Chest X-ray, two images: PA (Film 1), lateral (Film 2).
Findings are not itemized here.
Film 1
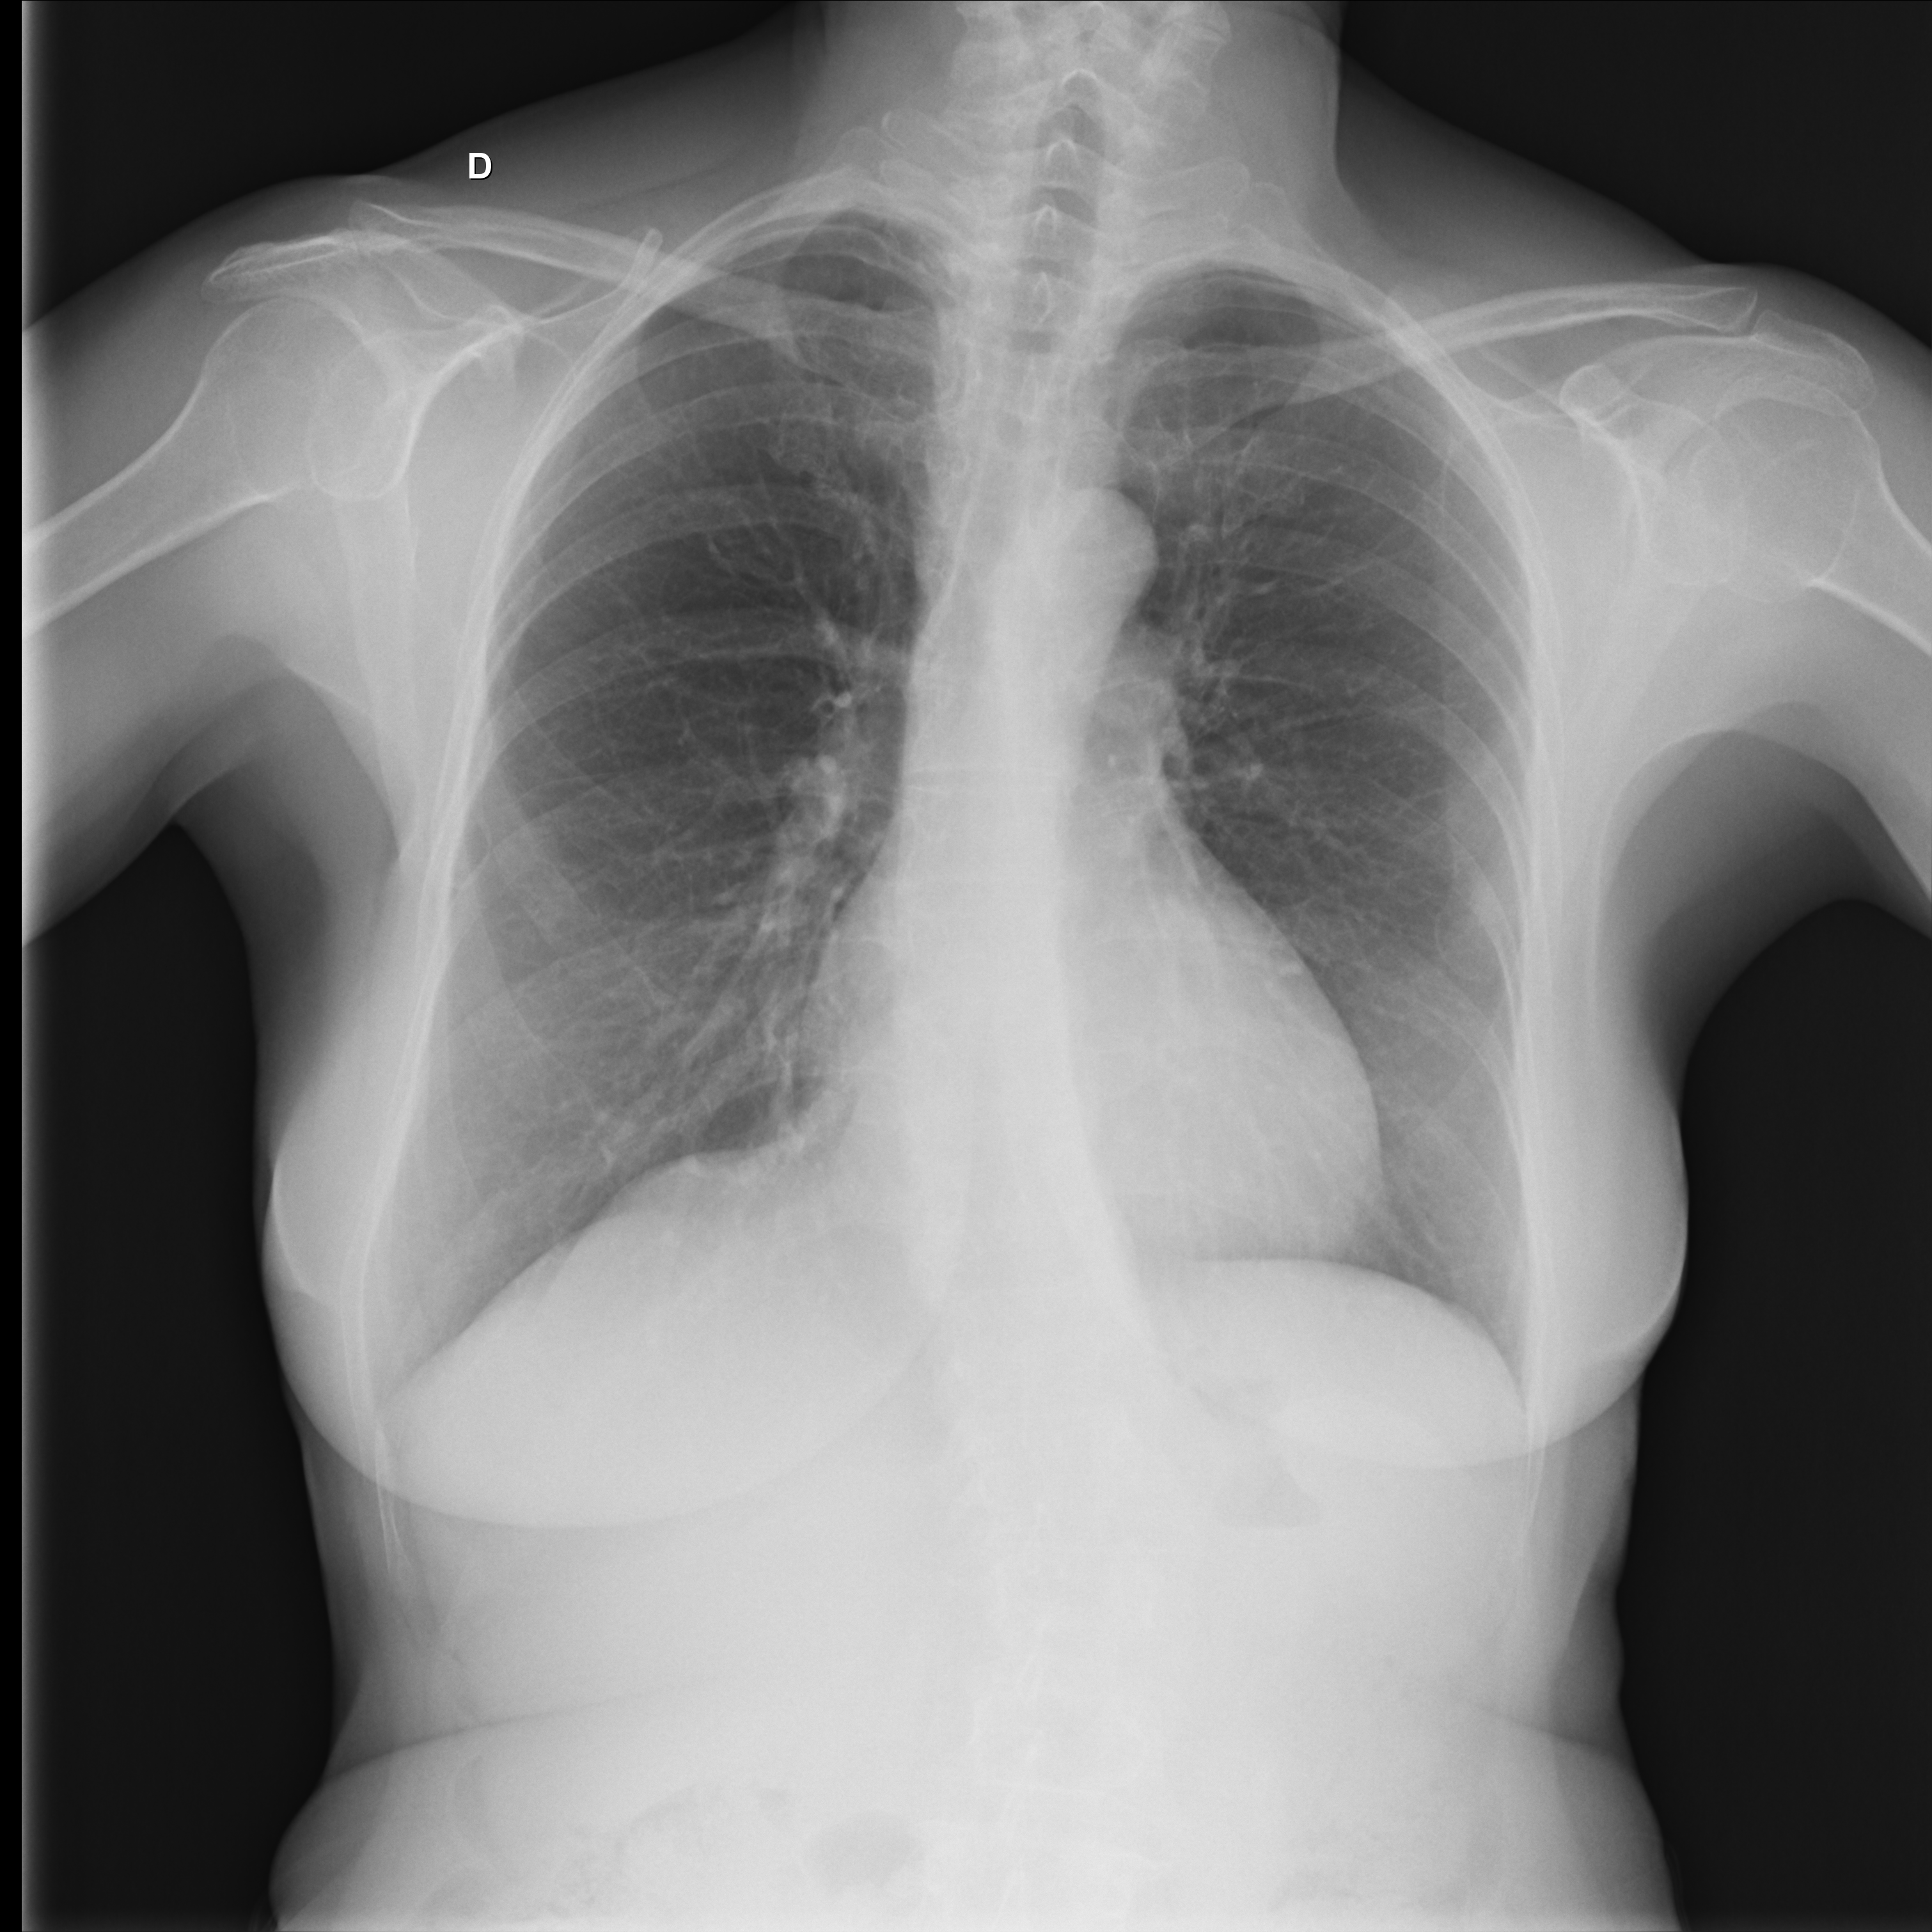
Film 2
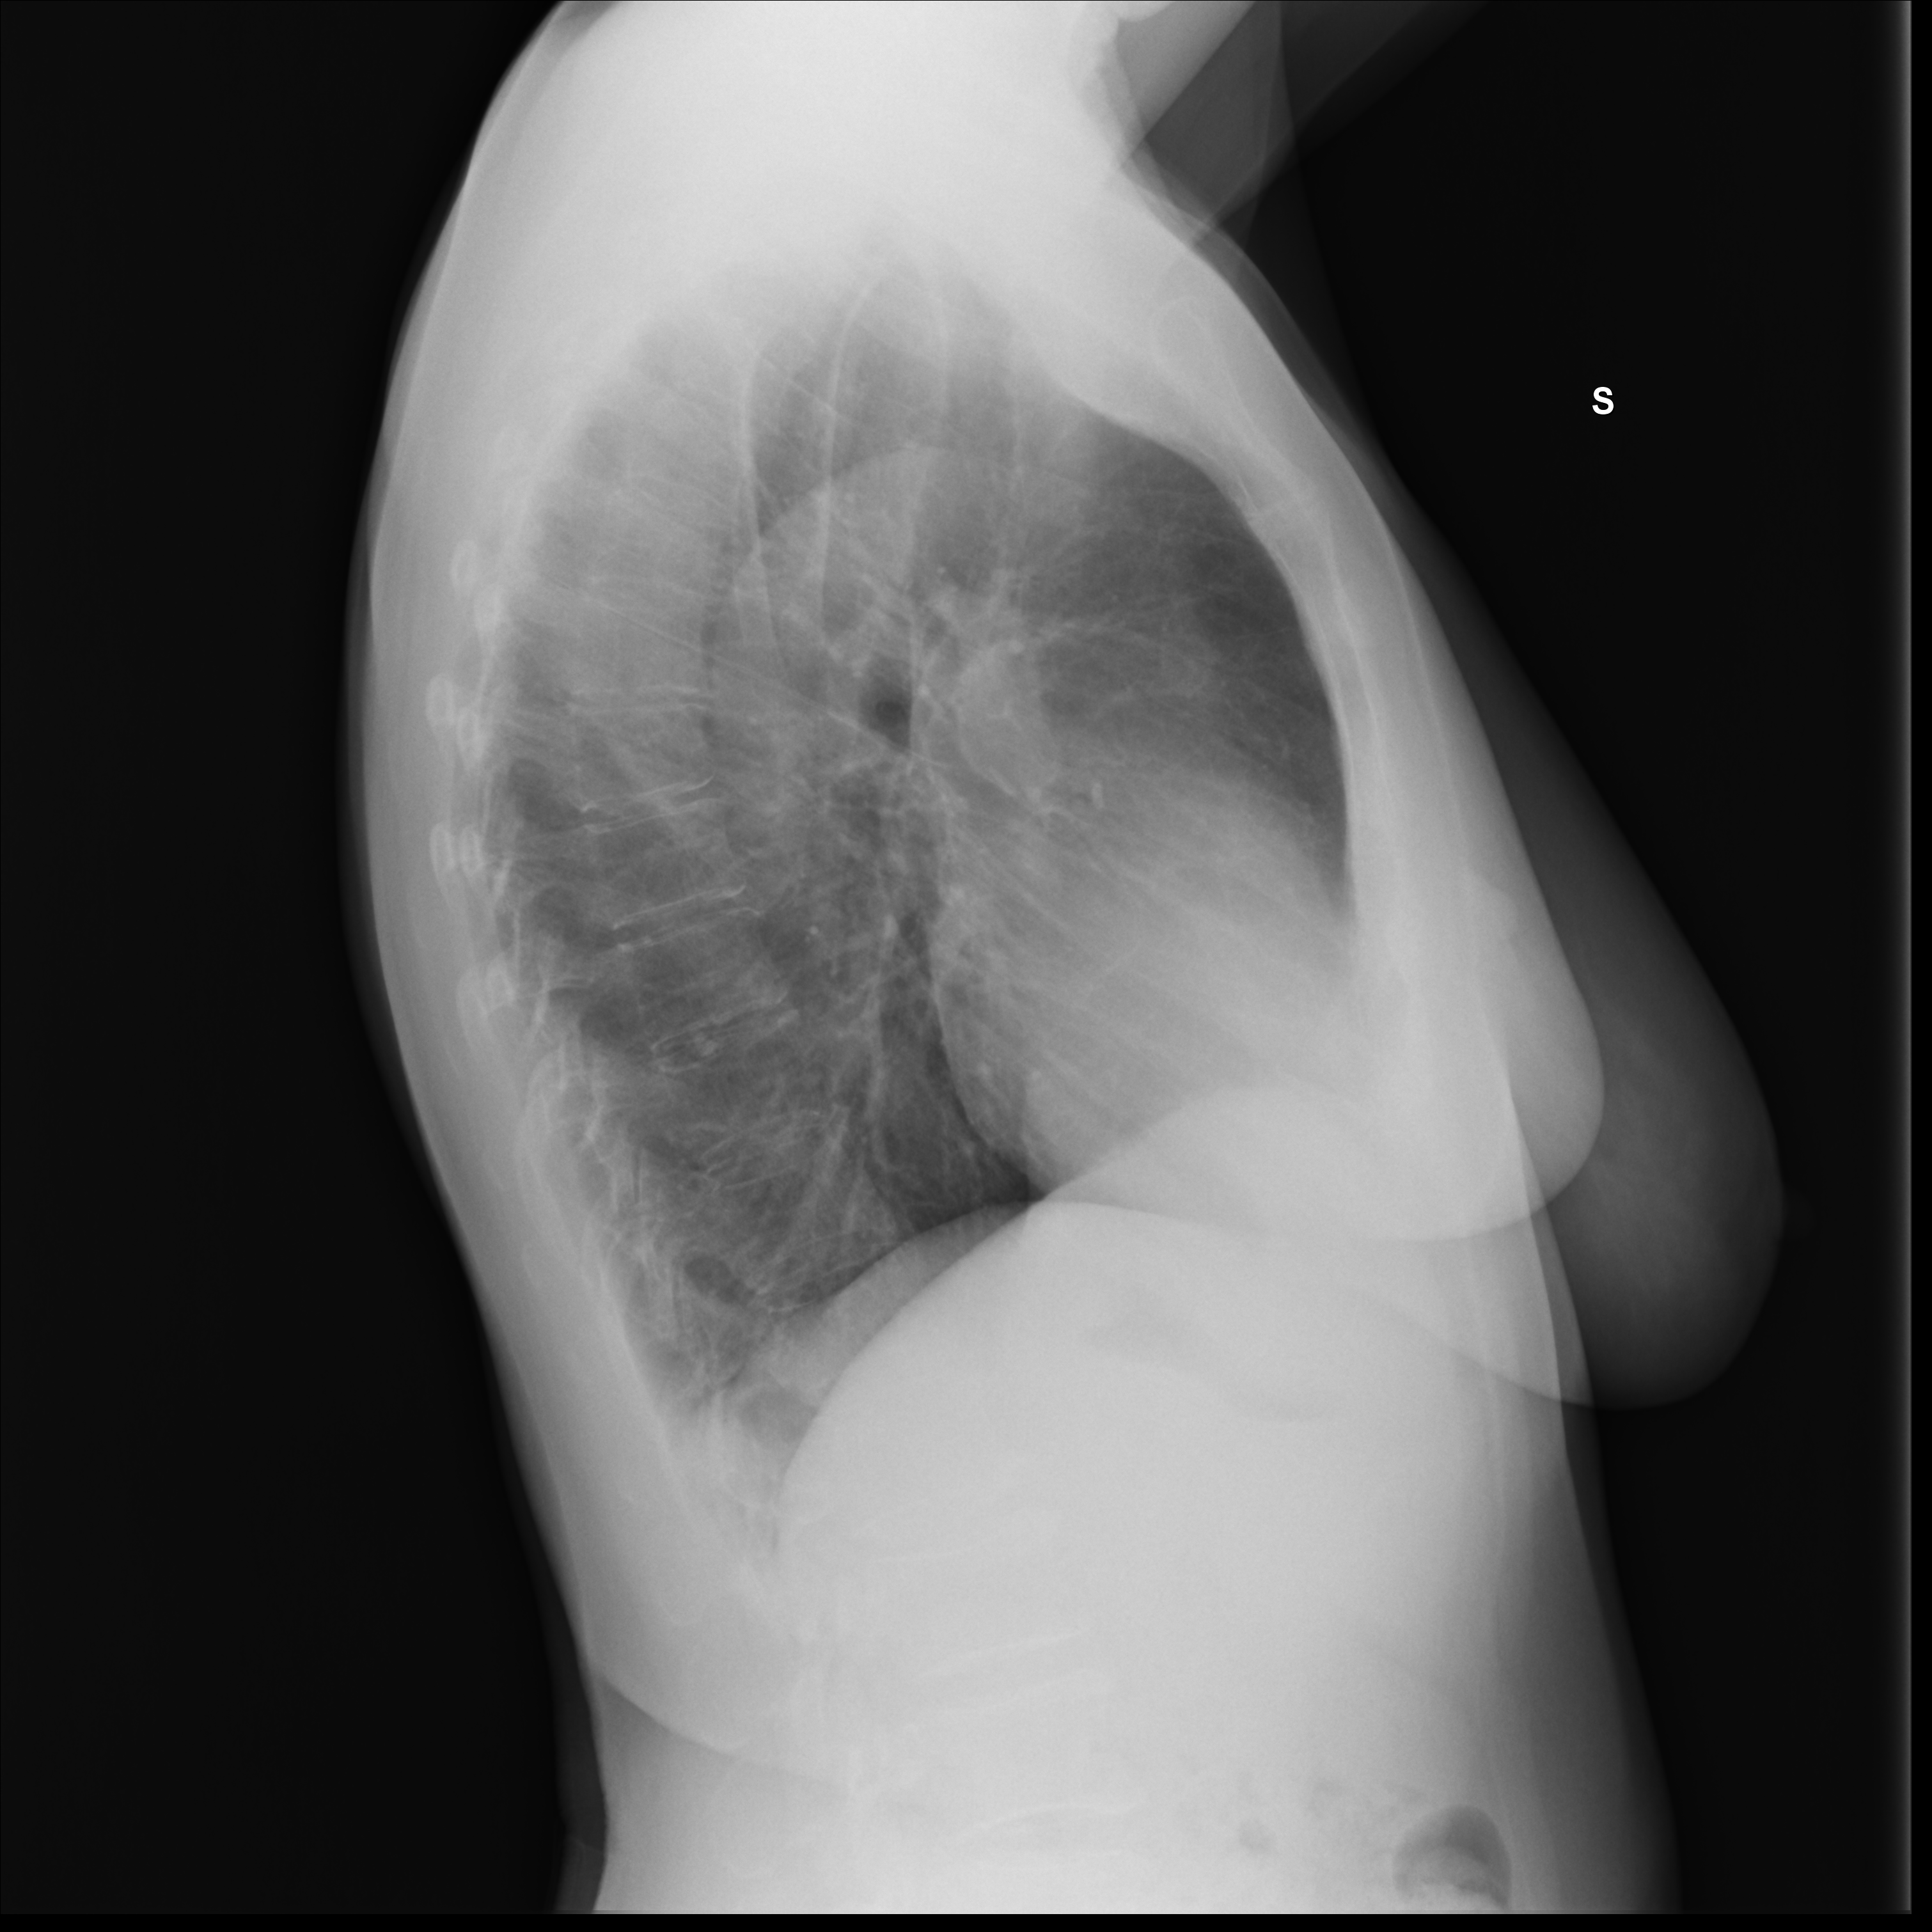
The patient tested negative for COVID-19 on a nasopharyngeal swab.
No apparent lung pathology was recorded.